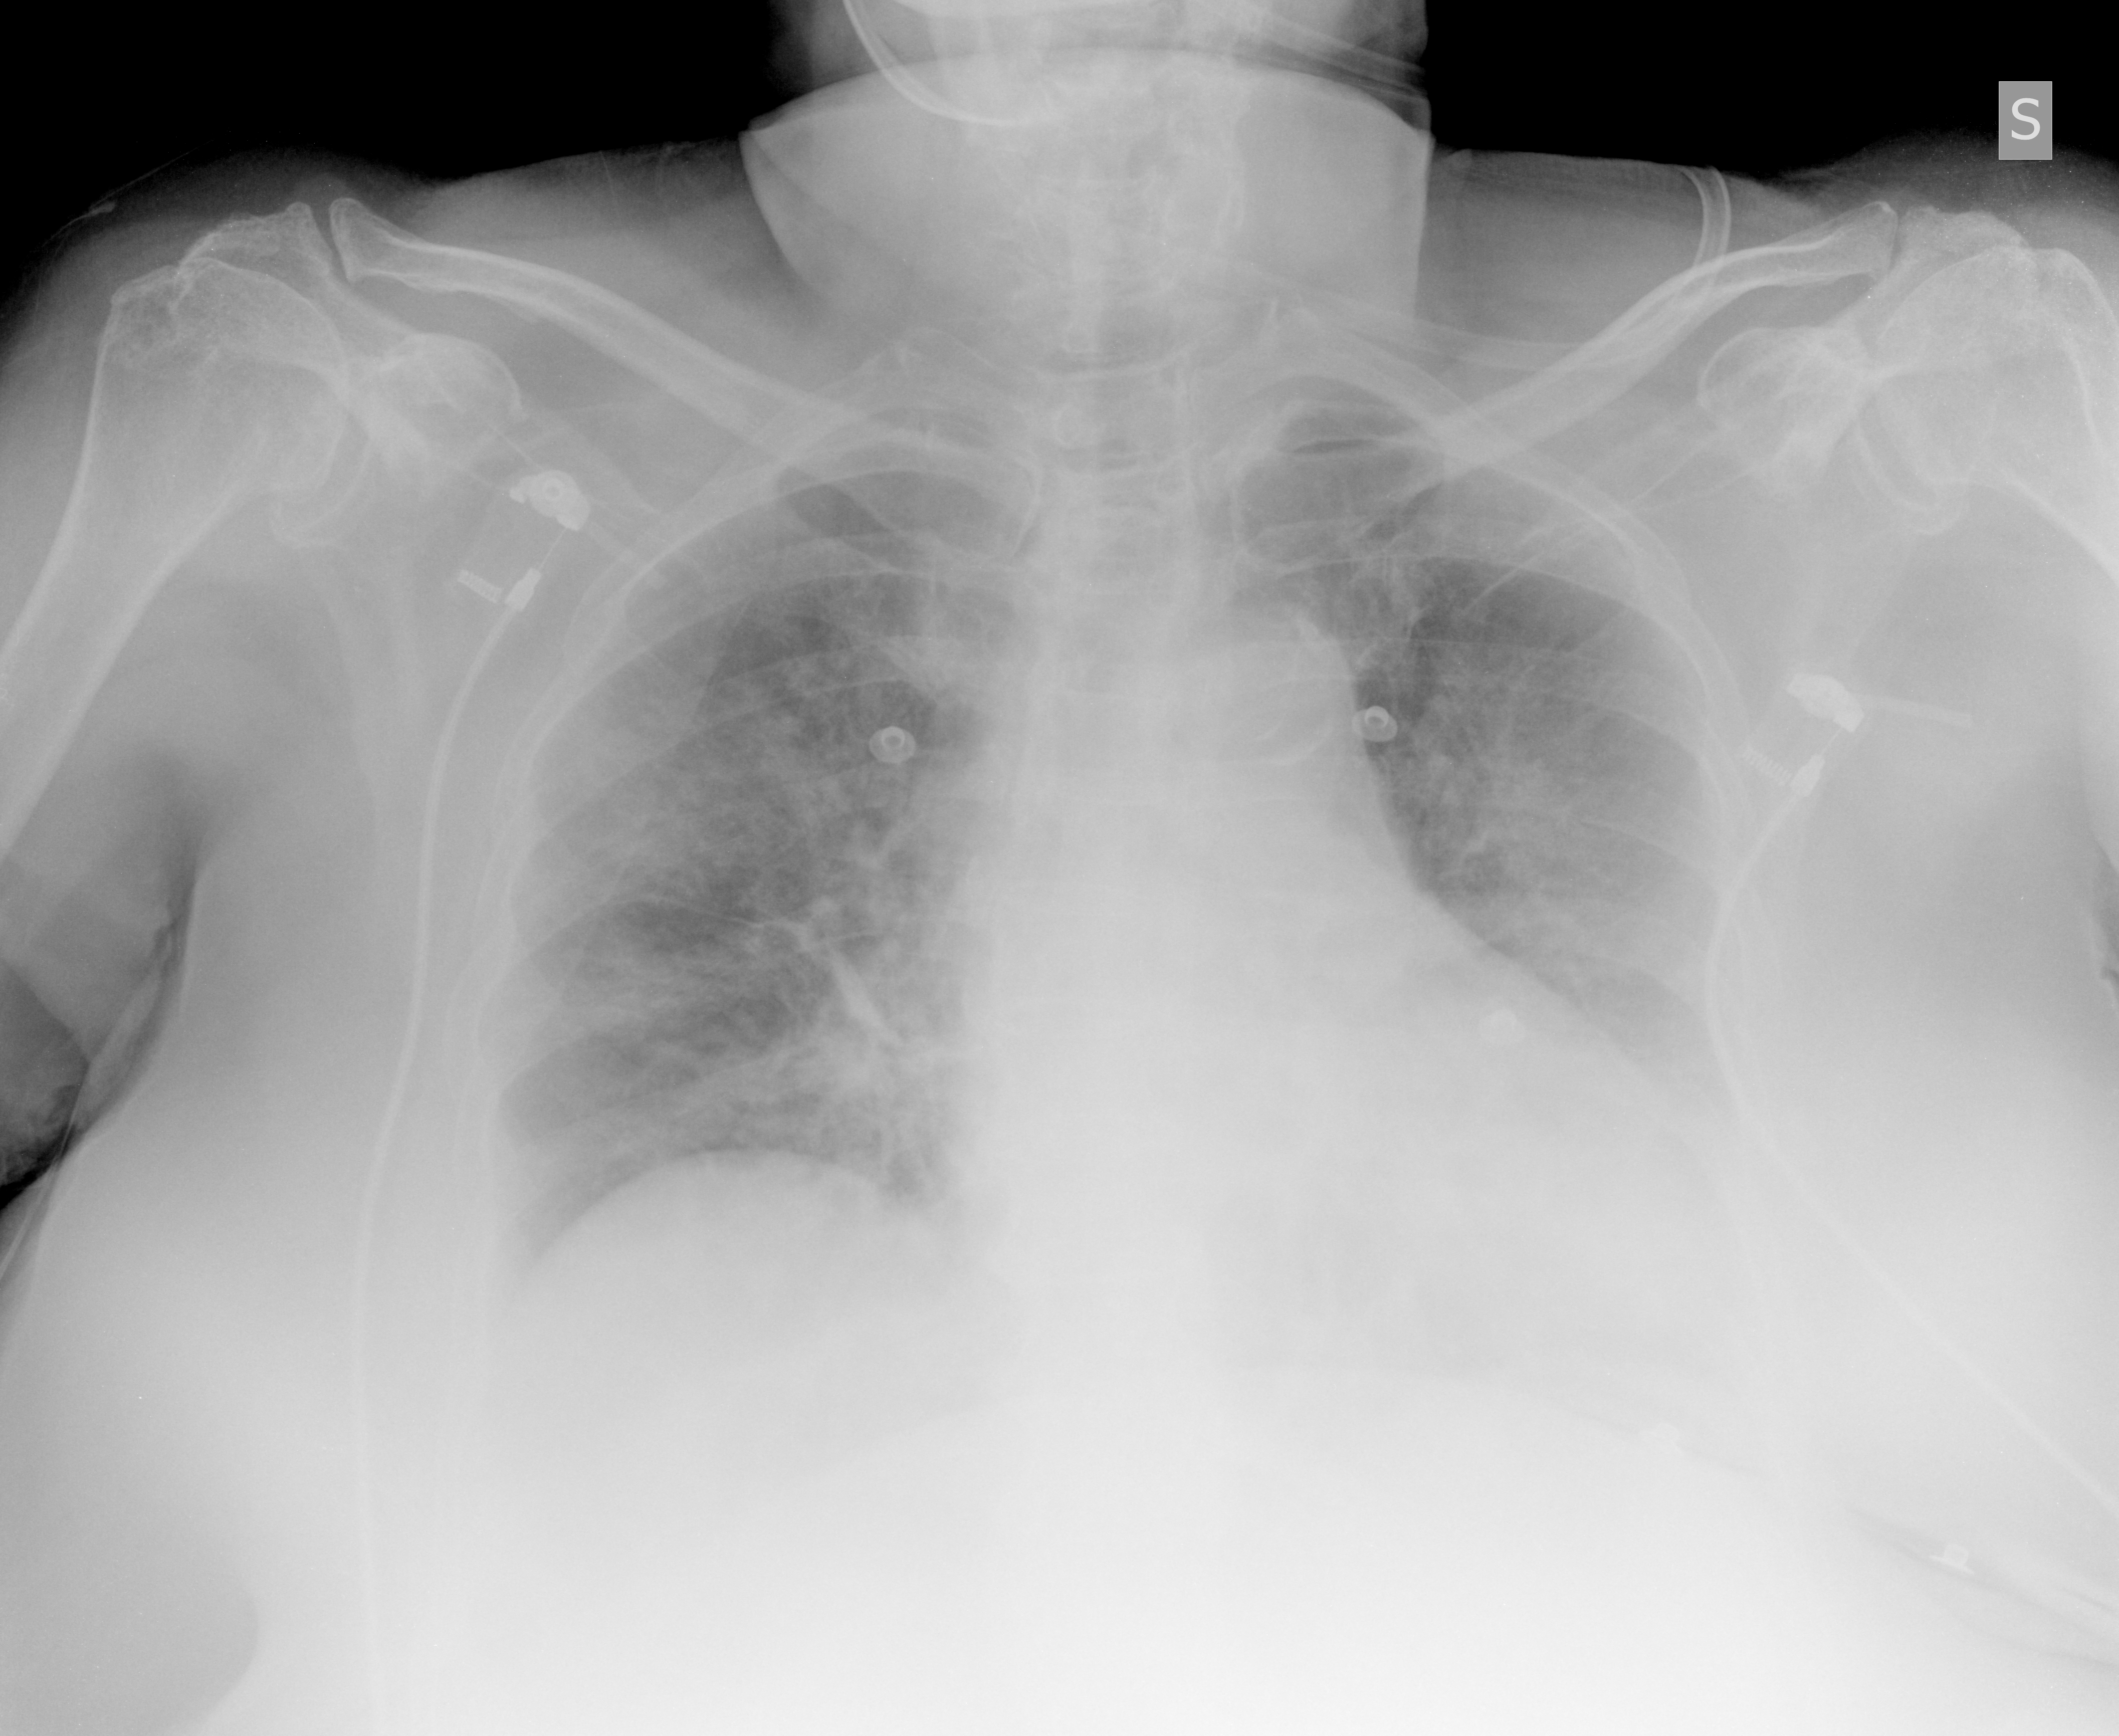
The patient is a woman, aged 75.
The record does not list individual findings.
Examination: chest radiograph, single AP (anteroposterior) view.
The patient's COVID-19 swab test came back positive.